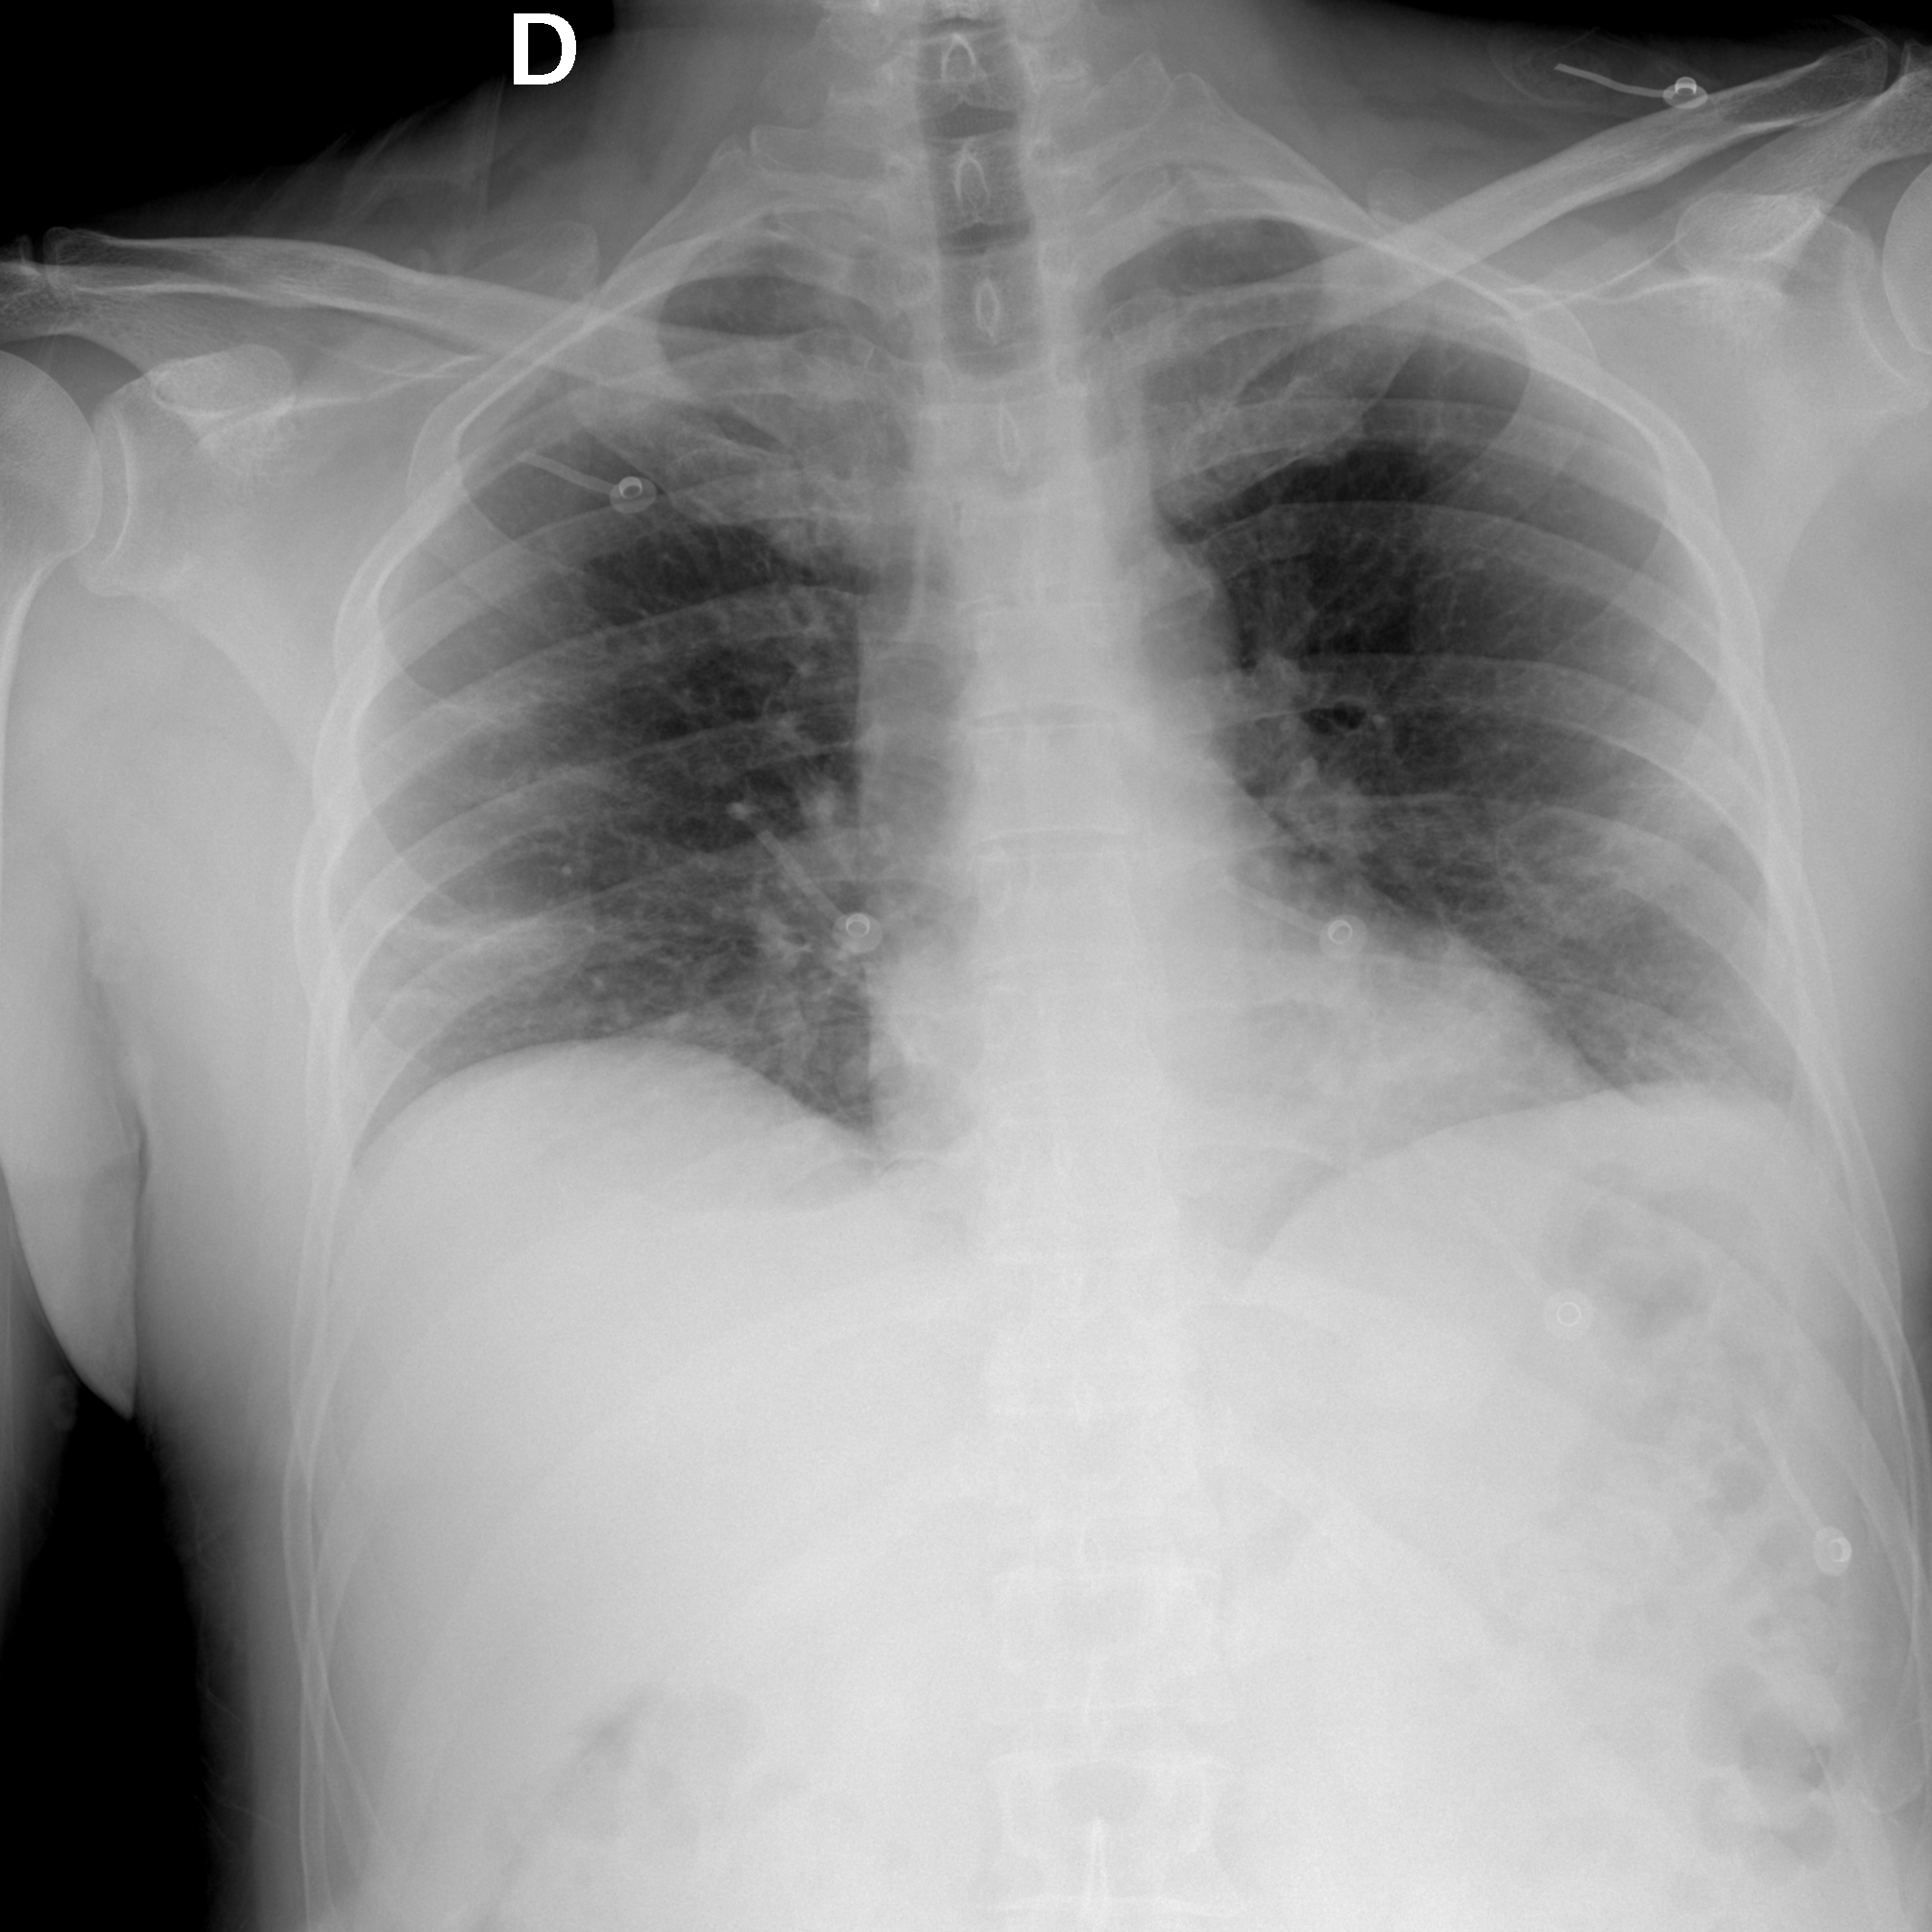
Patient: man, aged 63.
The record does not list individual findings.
Examination: chest radiograph, single AP view.
COVID-19 swab result:
Positive.